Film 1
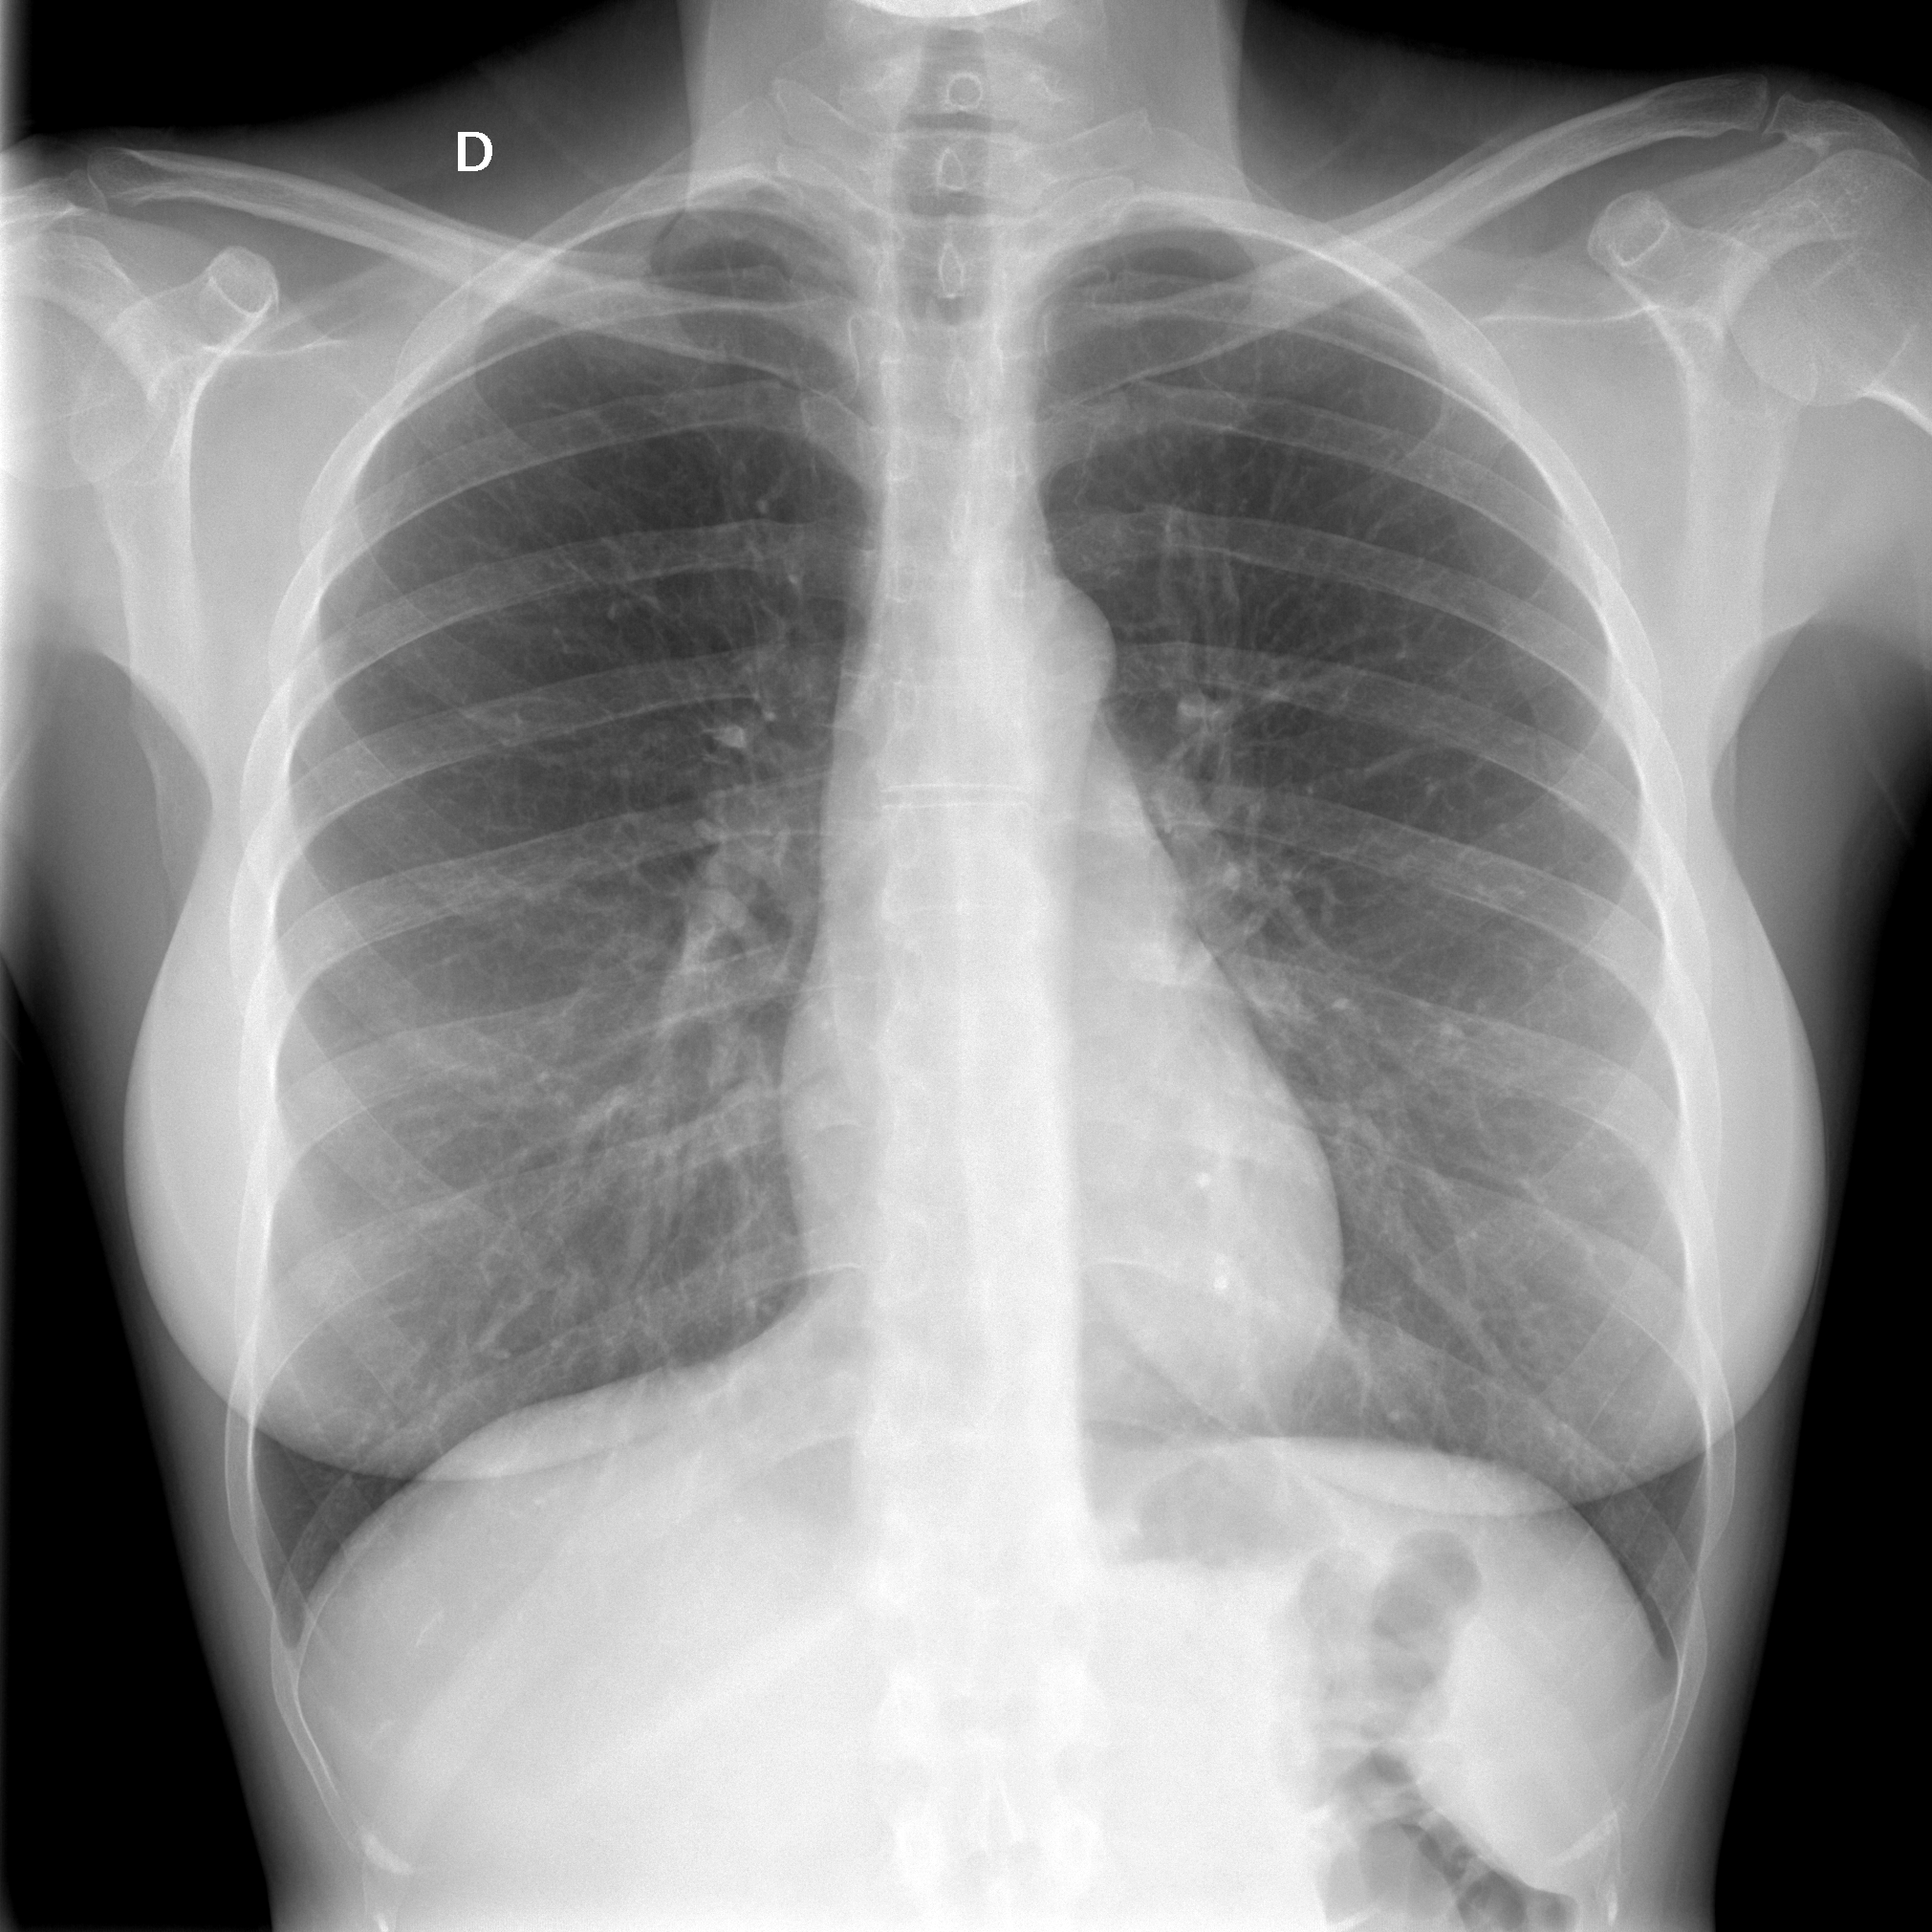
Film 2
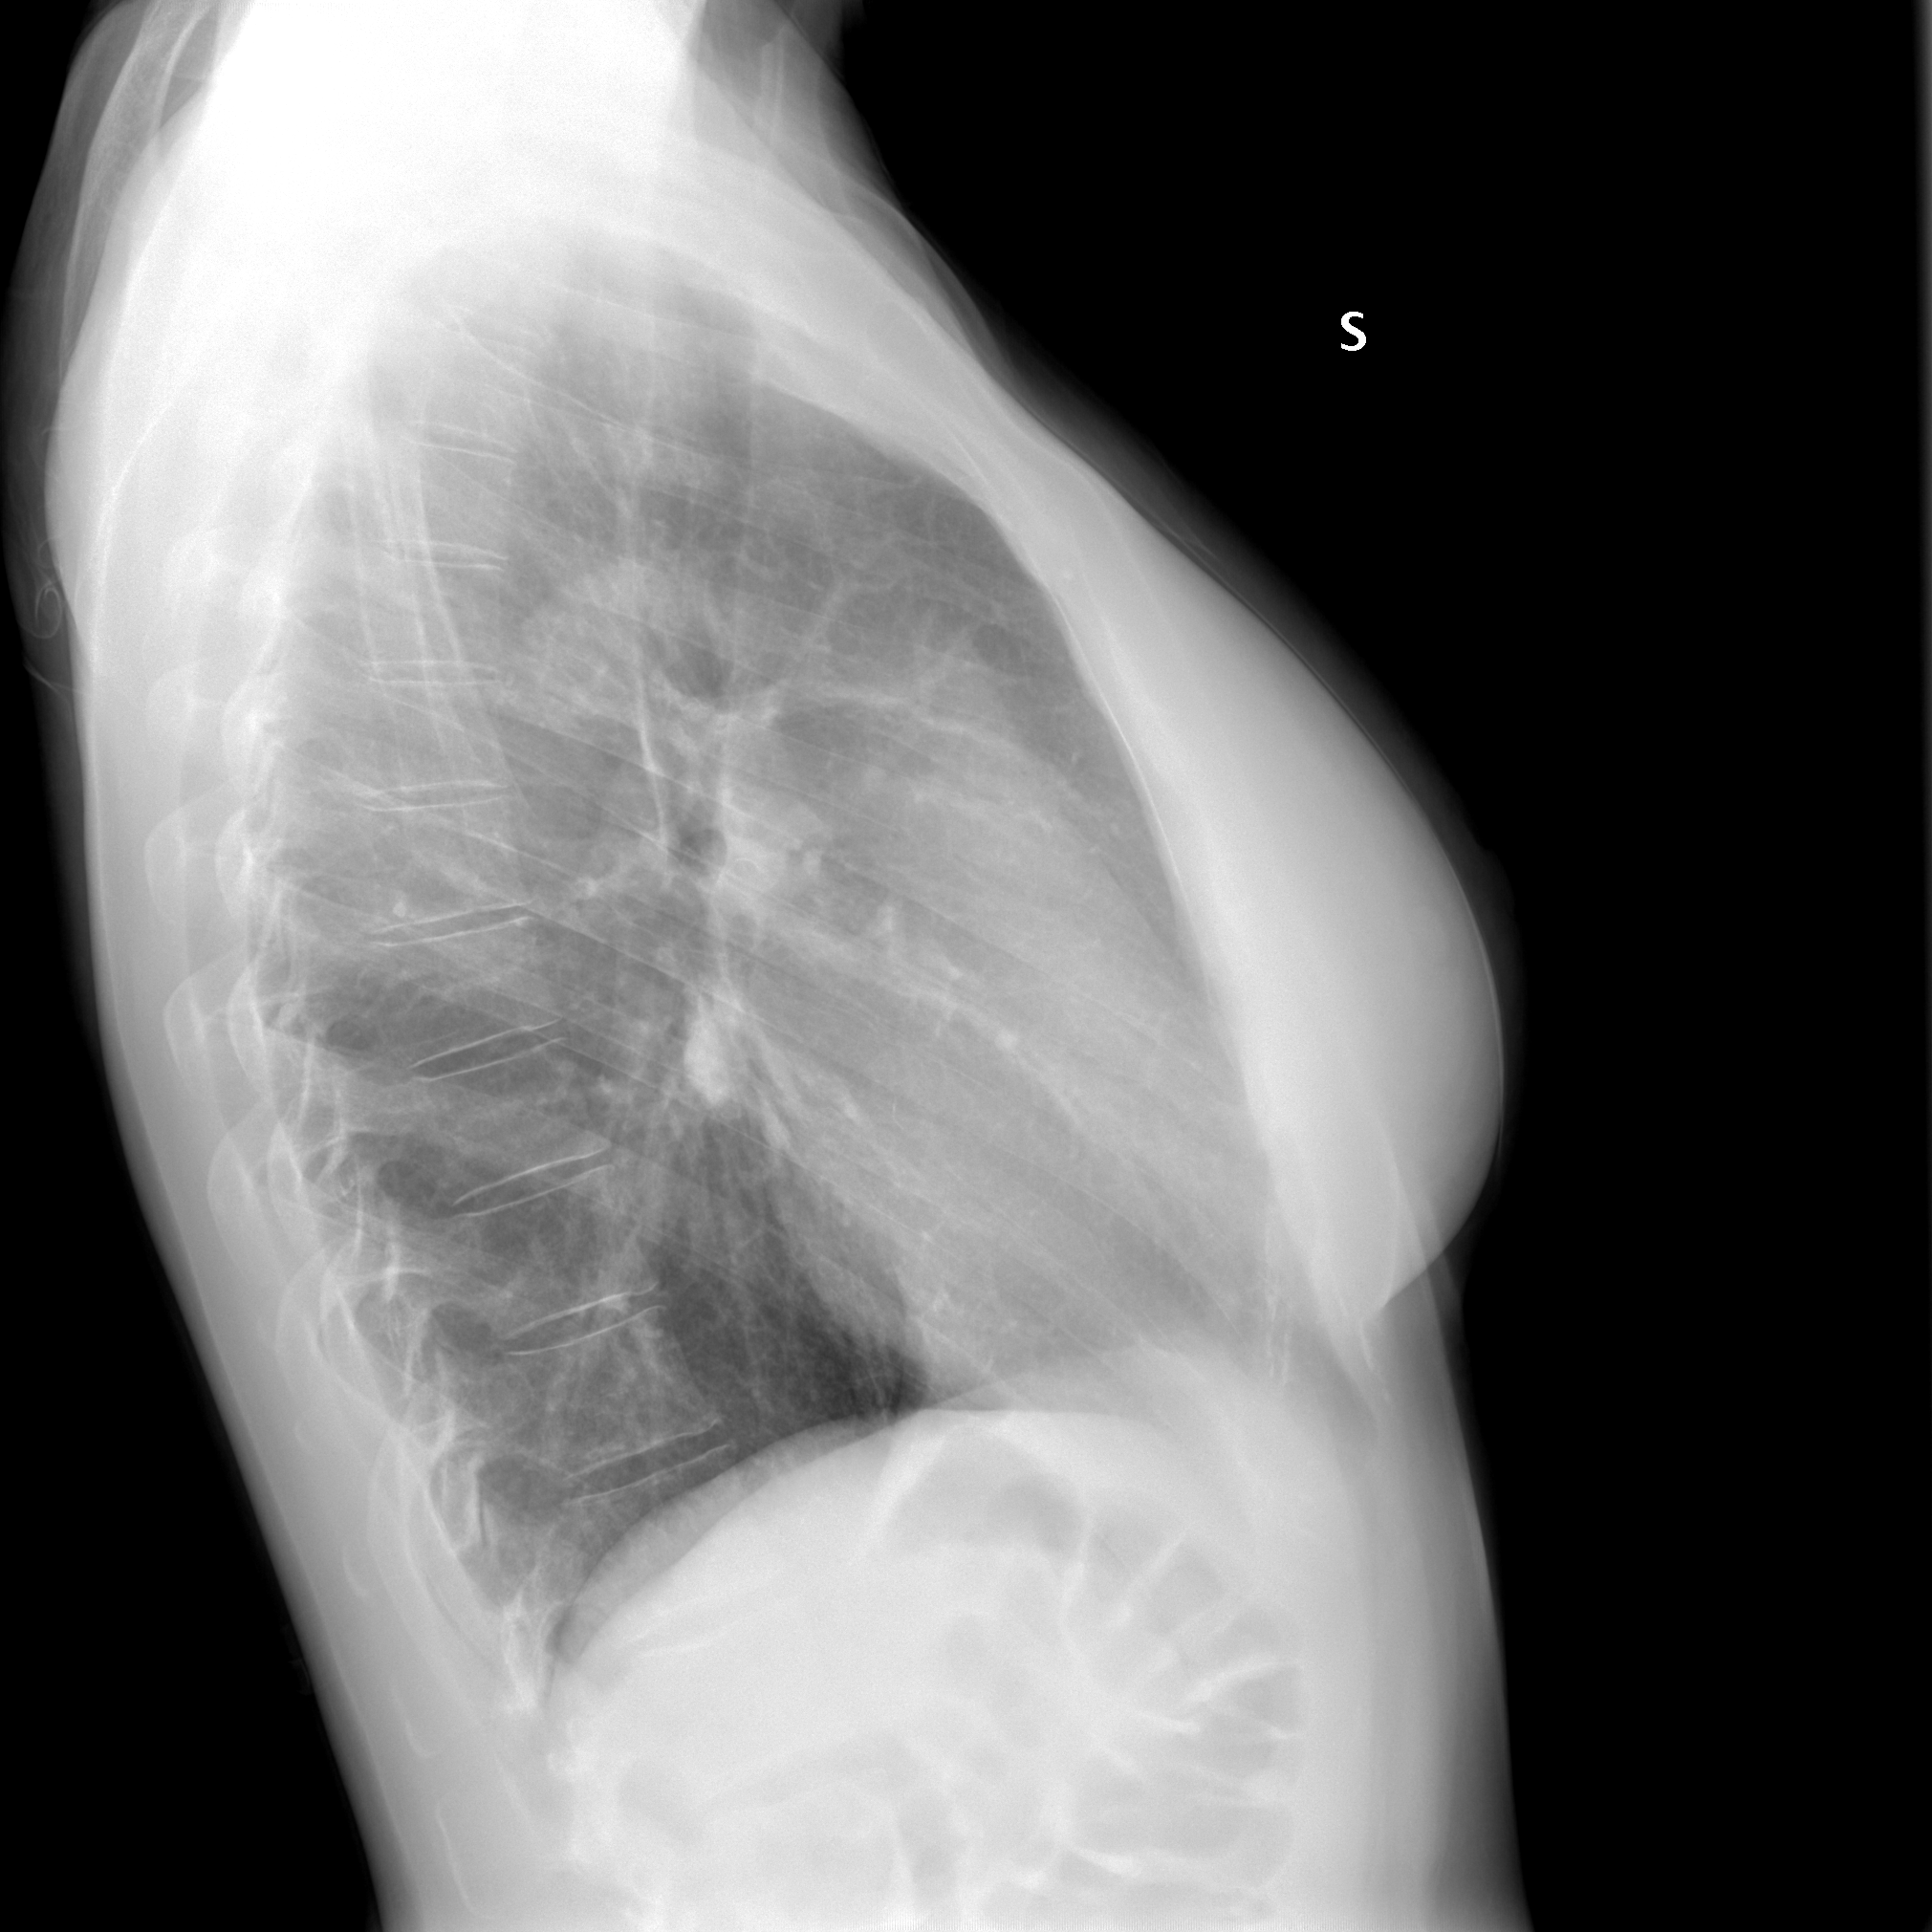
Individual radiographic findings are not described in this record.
Two chest films of the same patient: PA (Film 1), lateral (Film 2).
LABORATORY (SARS-CoV-2, nasopharyngeal swab):
Positive.